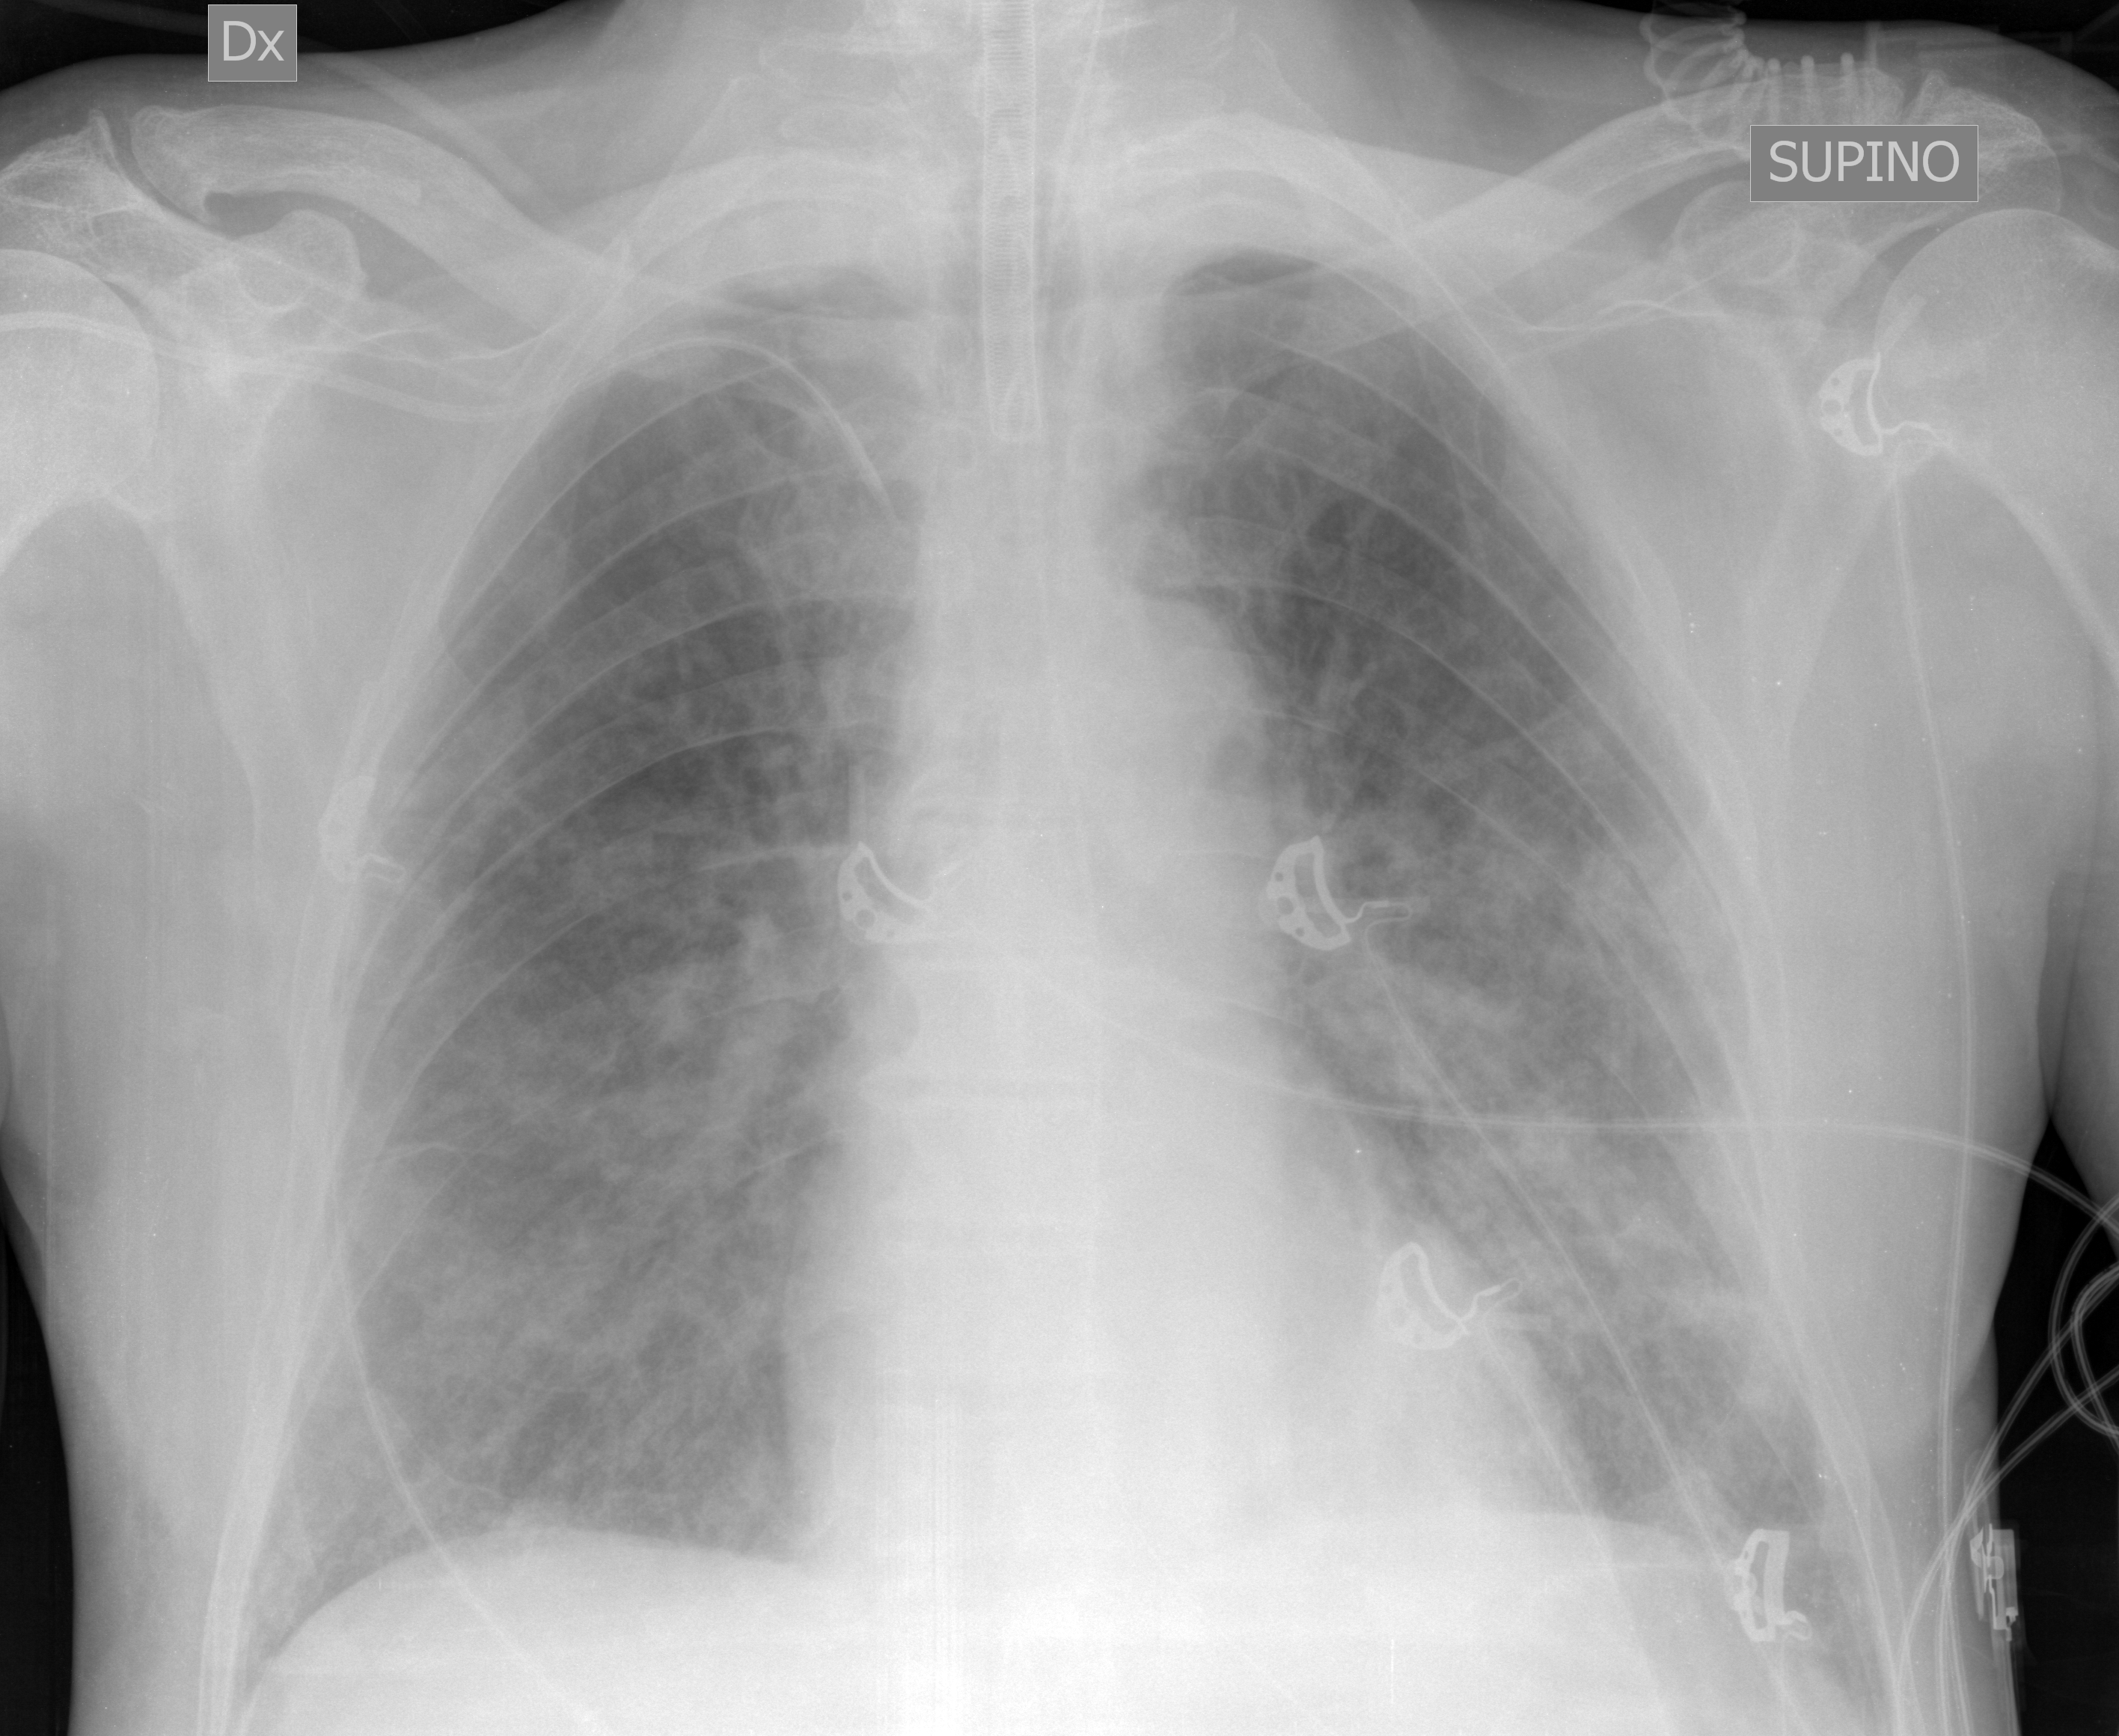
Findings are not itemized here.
Plain film of the chest, AP view.
The patient's COVID-19 swab test came back positive.